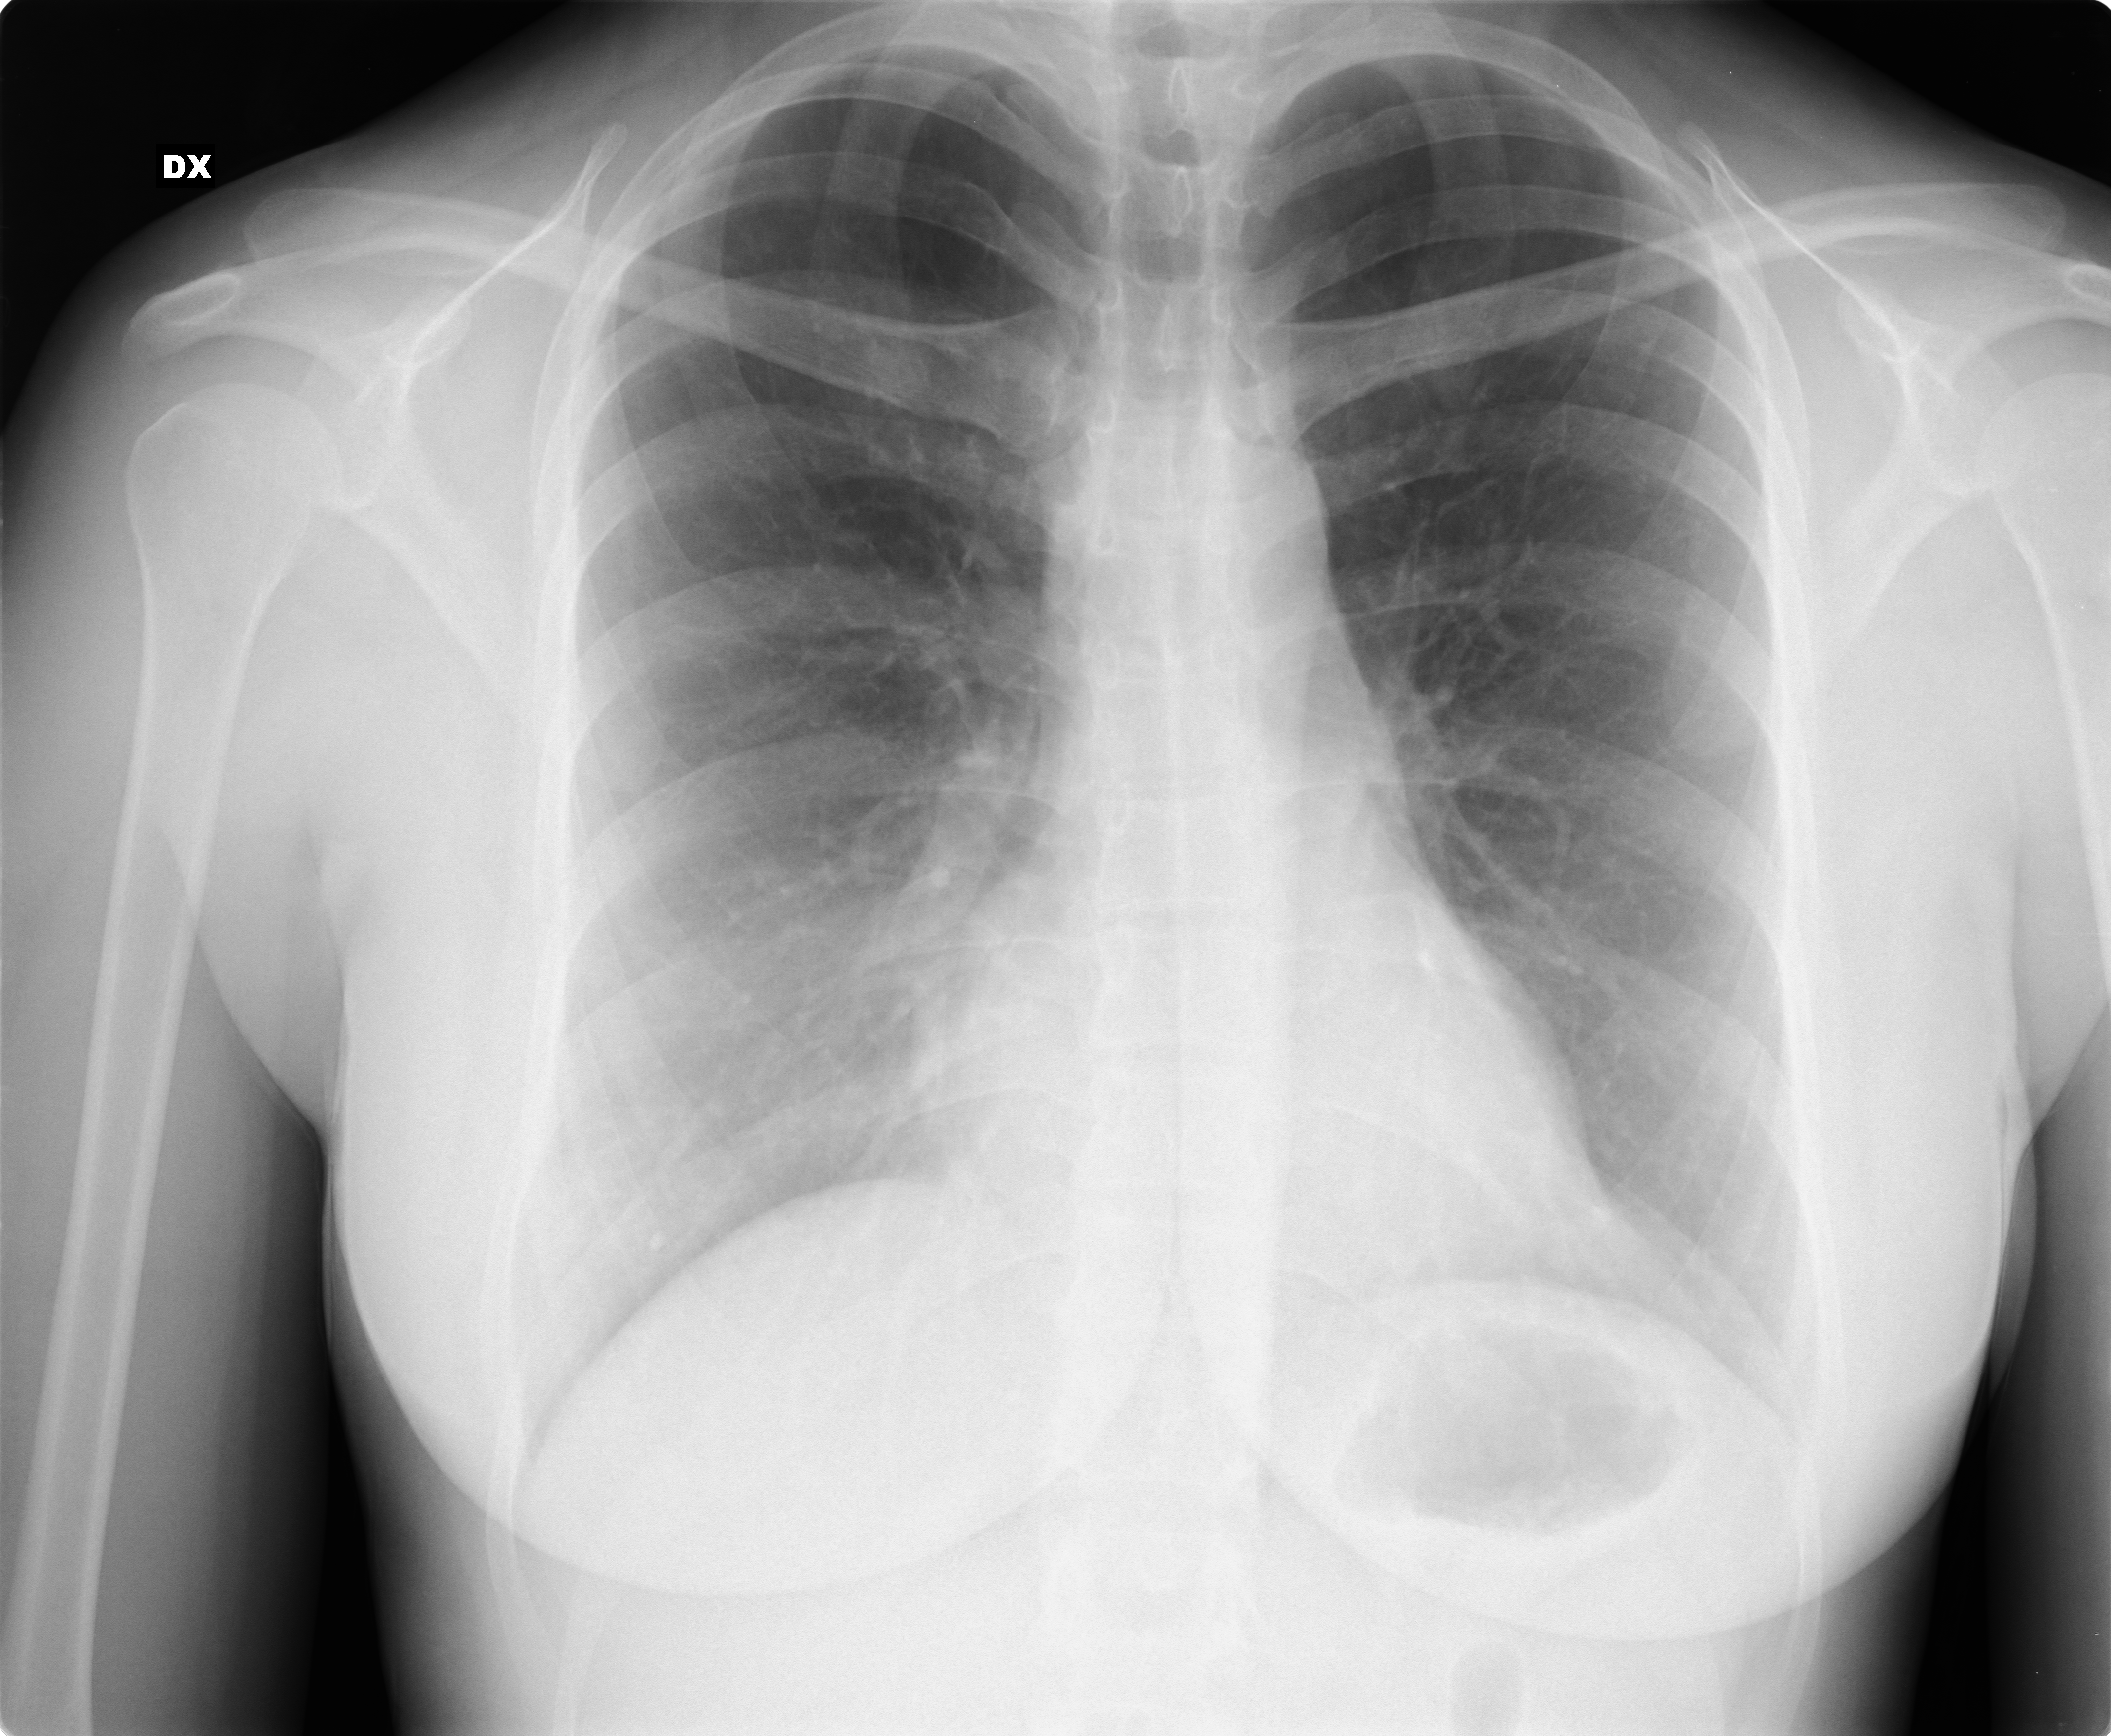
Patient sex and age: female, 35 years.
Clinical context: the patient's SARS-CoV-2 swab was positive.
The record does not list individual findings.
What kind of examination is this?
Chest X-ray (CXR).
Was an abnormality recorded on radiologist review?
No. Radiologists recorded no apparent lung abnormality.